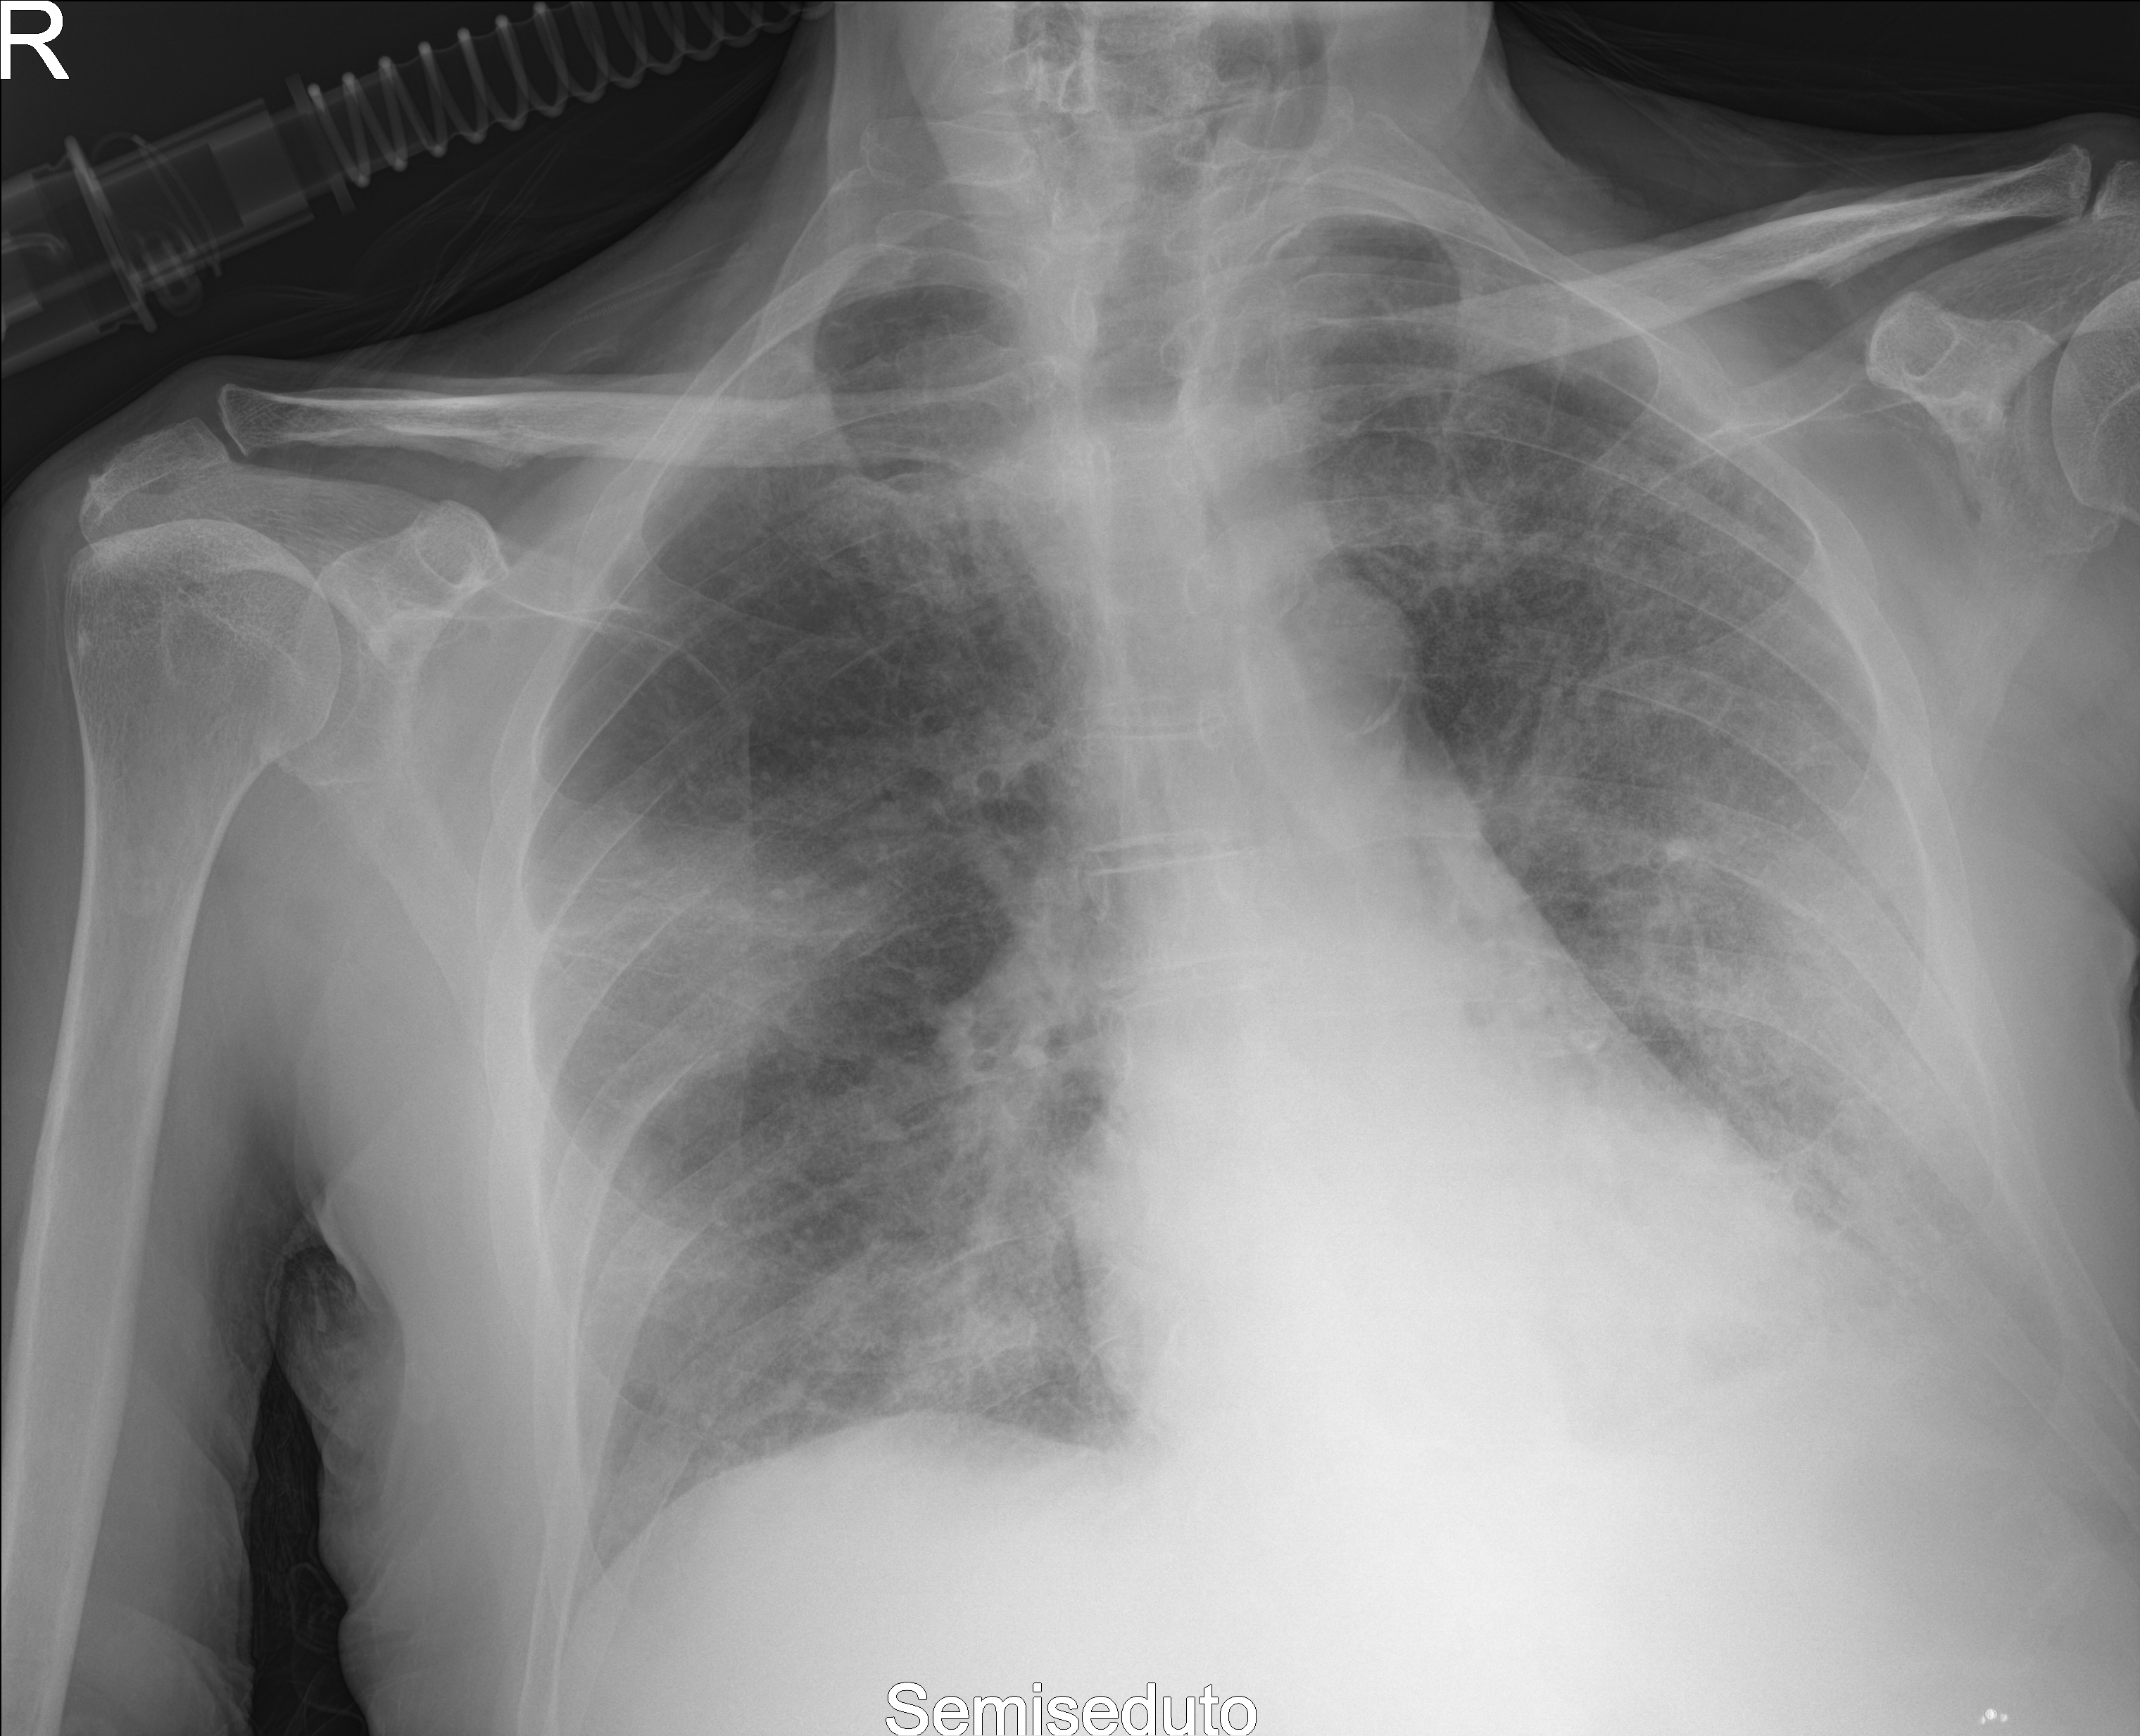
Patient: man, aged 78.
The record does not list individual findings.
This is a chest radiograph in the AP (anteroposterior) projection.
COVID-19 swab result:
Positive.